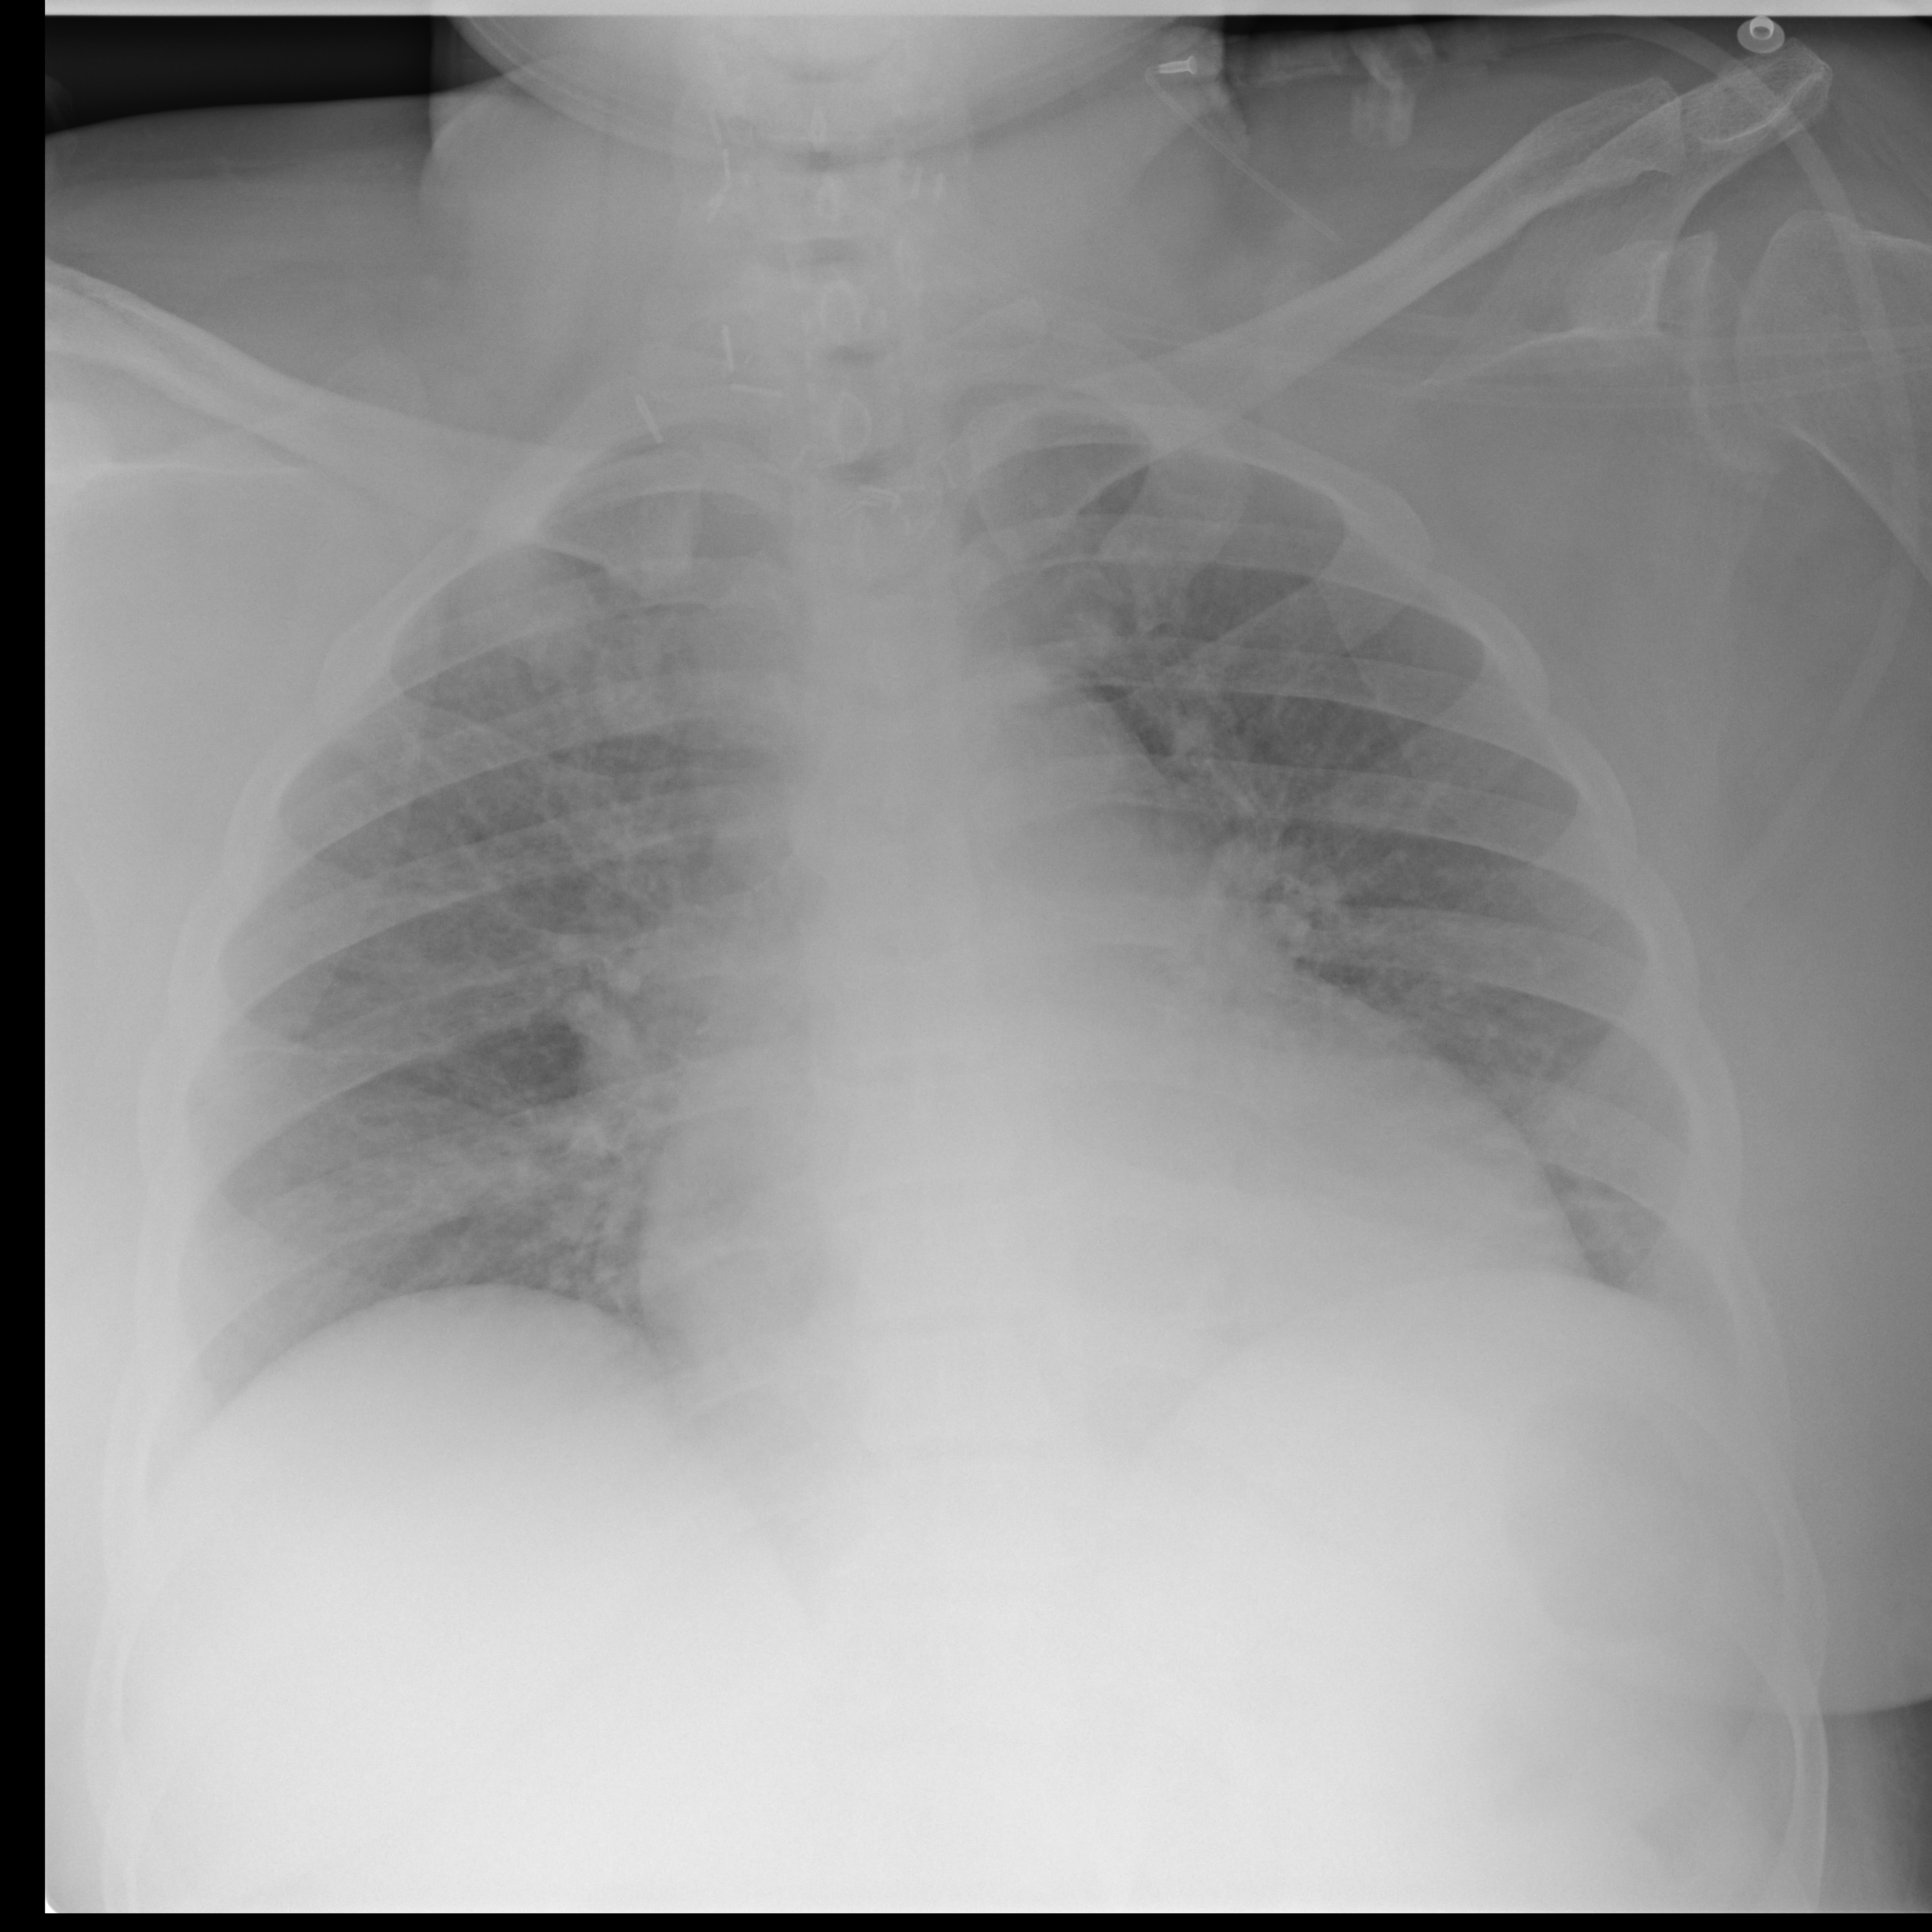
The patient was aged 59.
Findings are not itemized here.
Examination: chest X-ray
Sex: female
Radiologist review: no apparent lung pathology
COVID-19 swab: negative (virus not detected)